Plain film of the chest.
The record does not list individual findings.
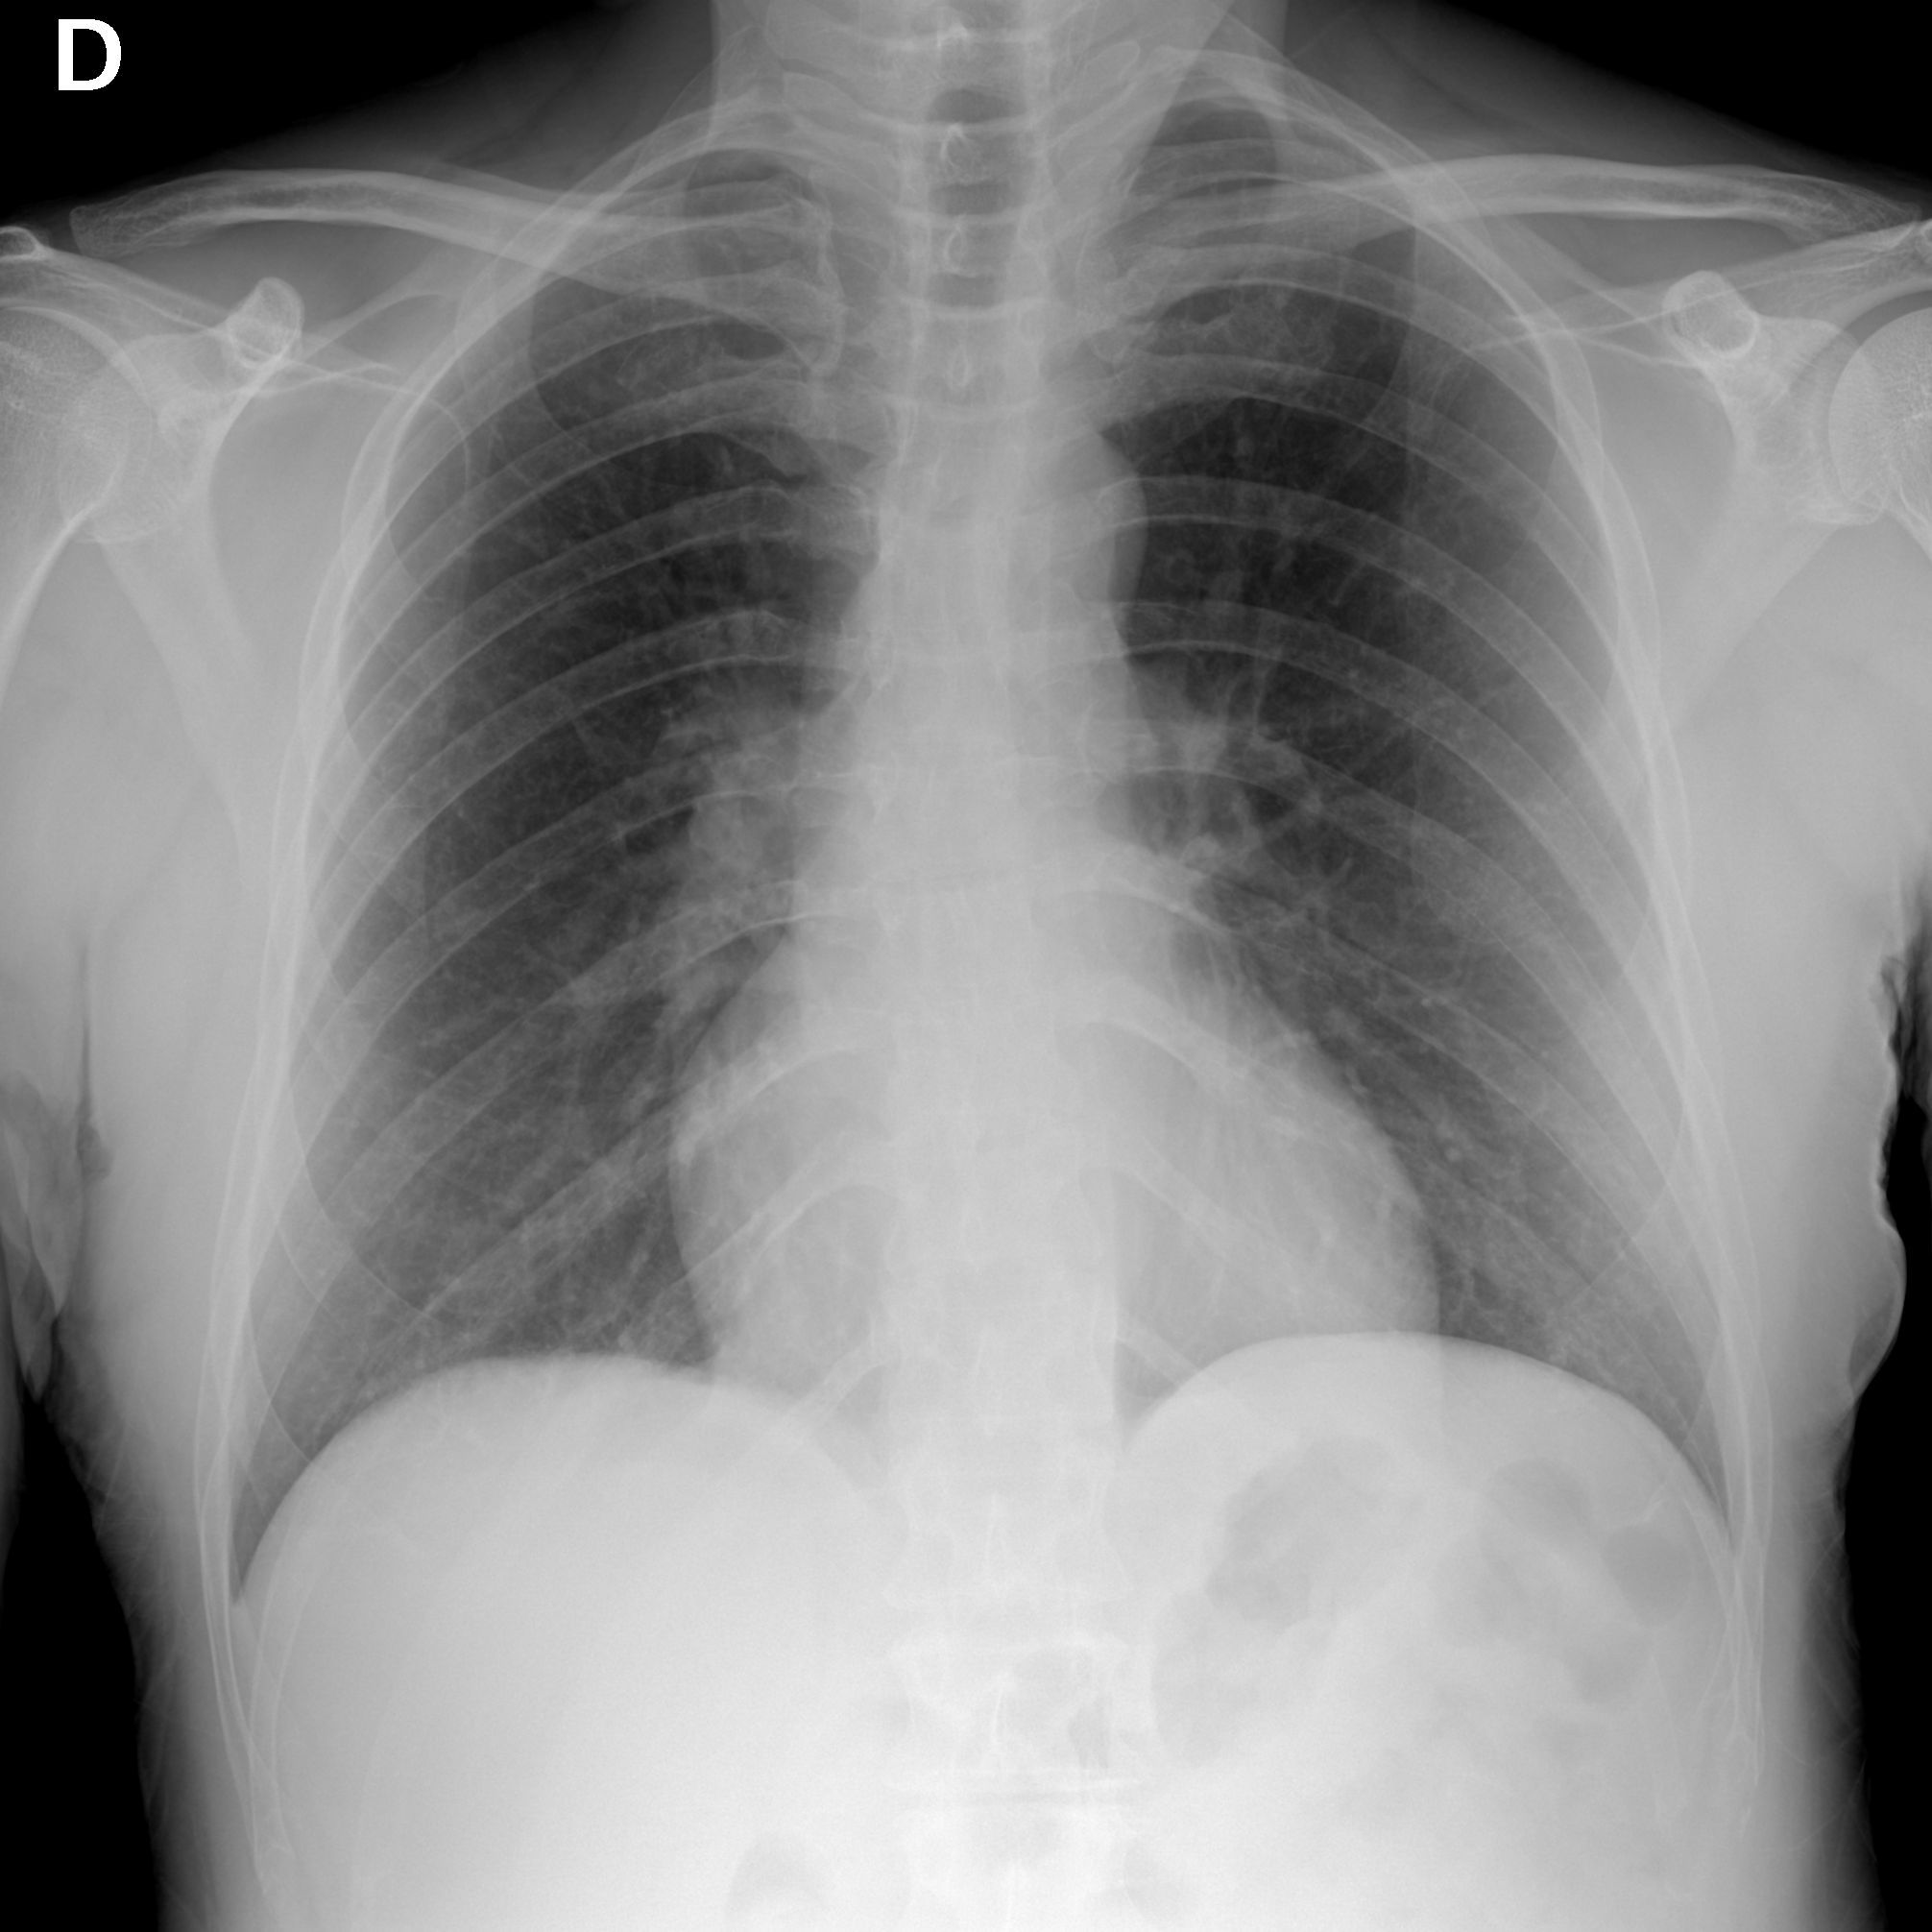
COVID-19 swab result:
Positive (virus detected).